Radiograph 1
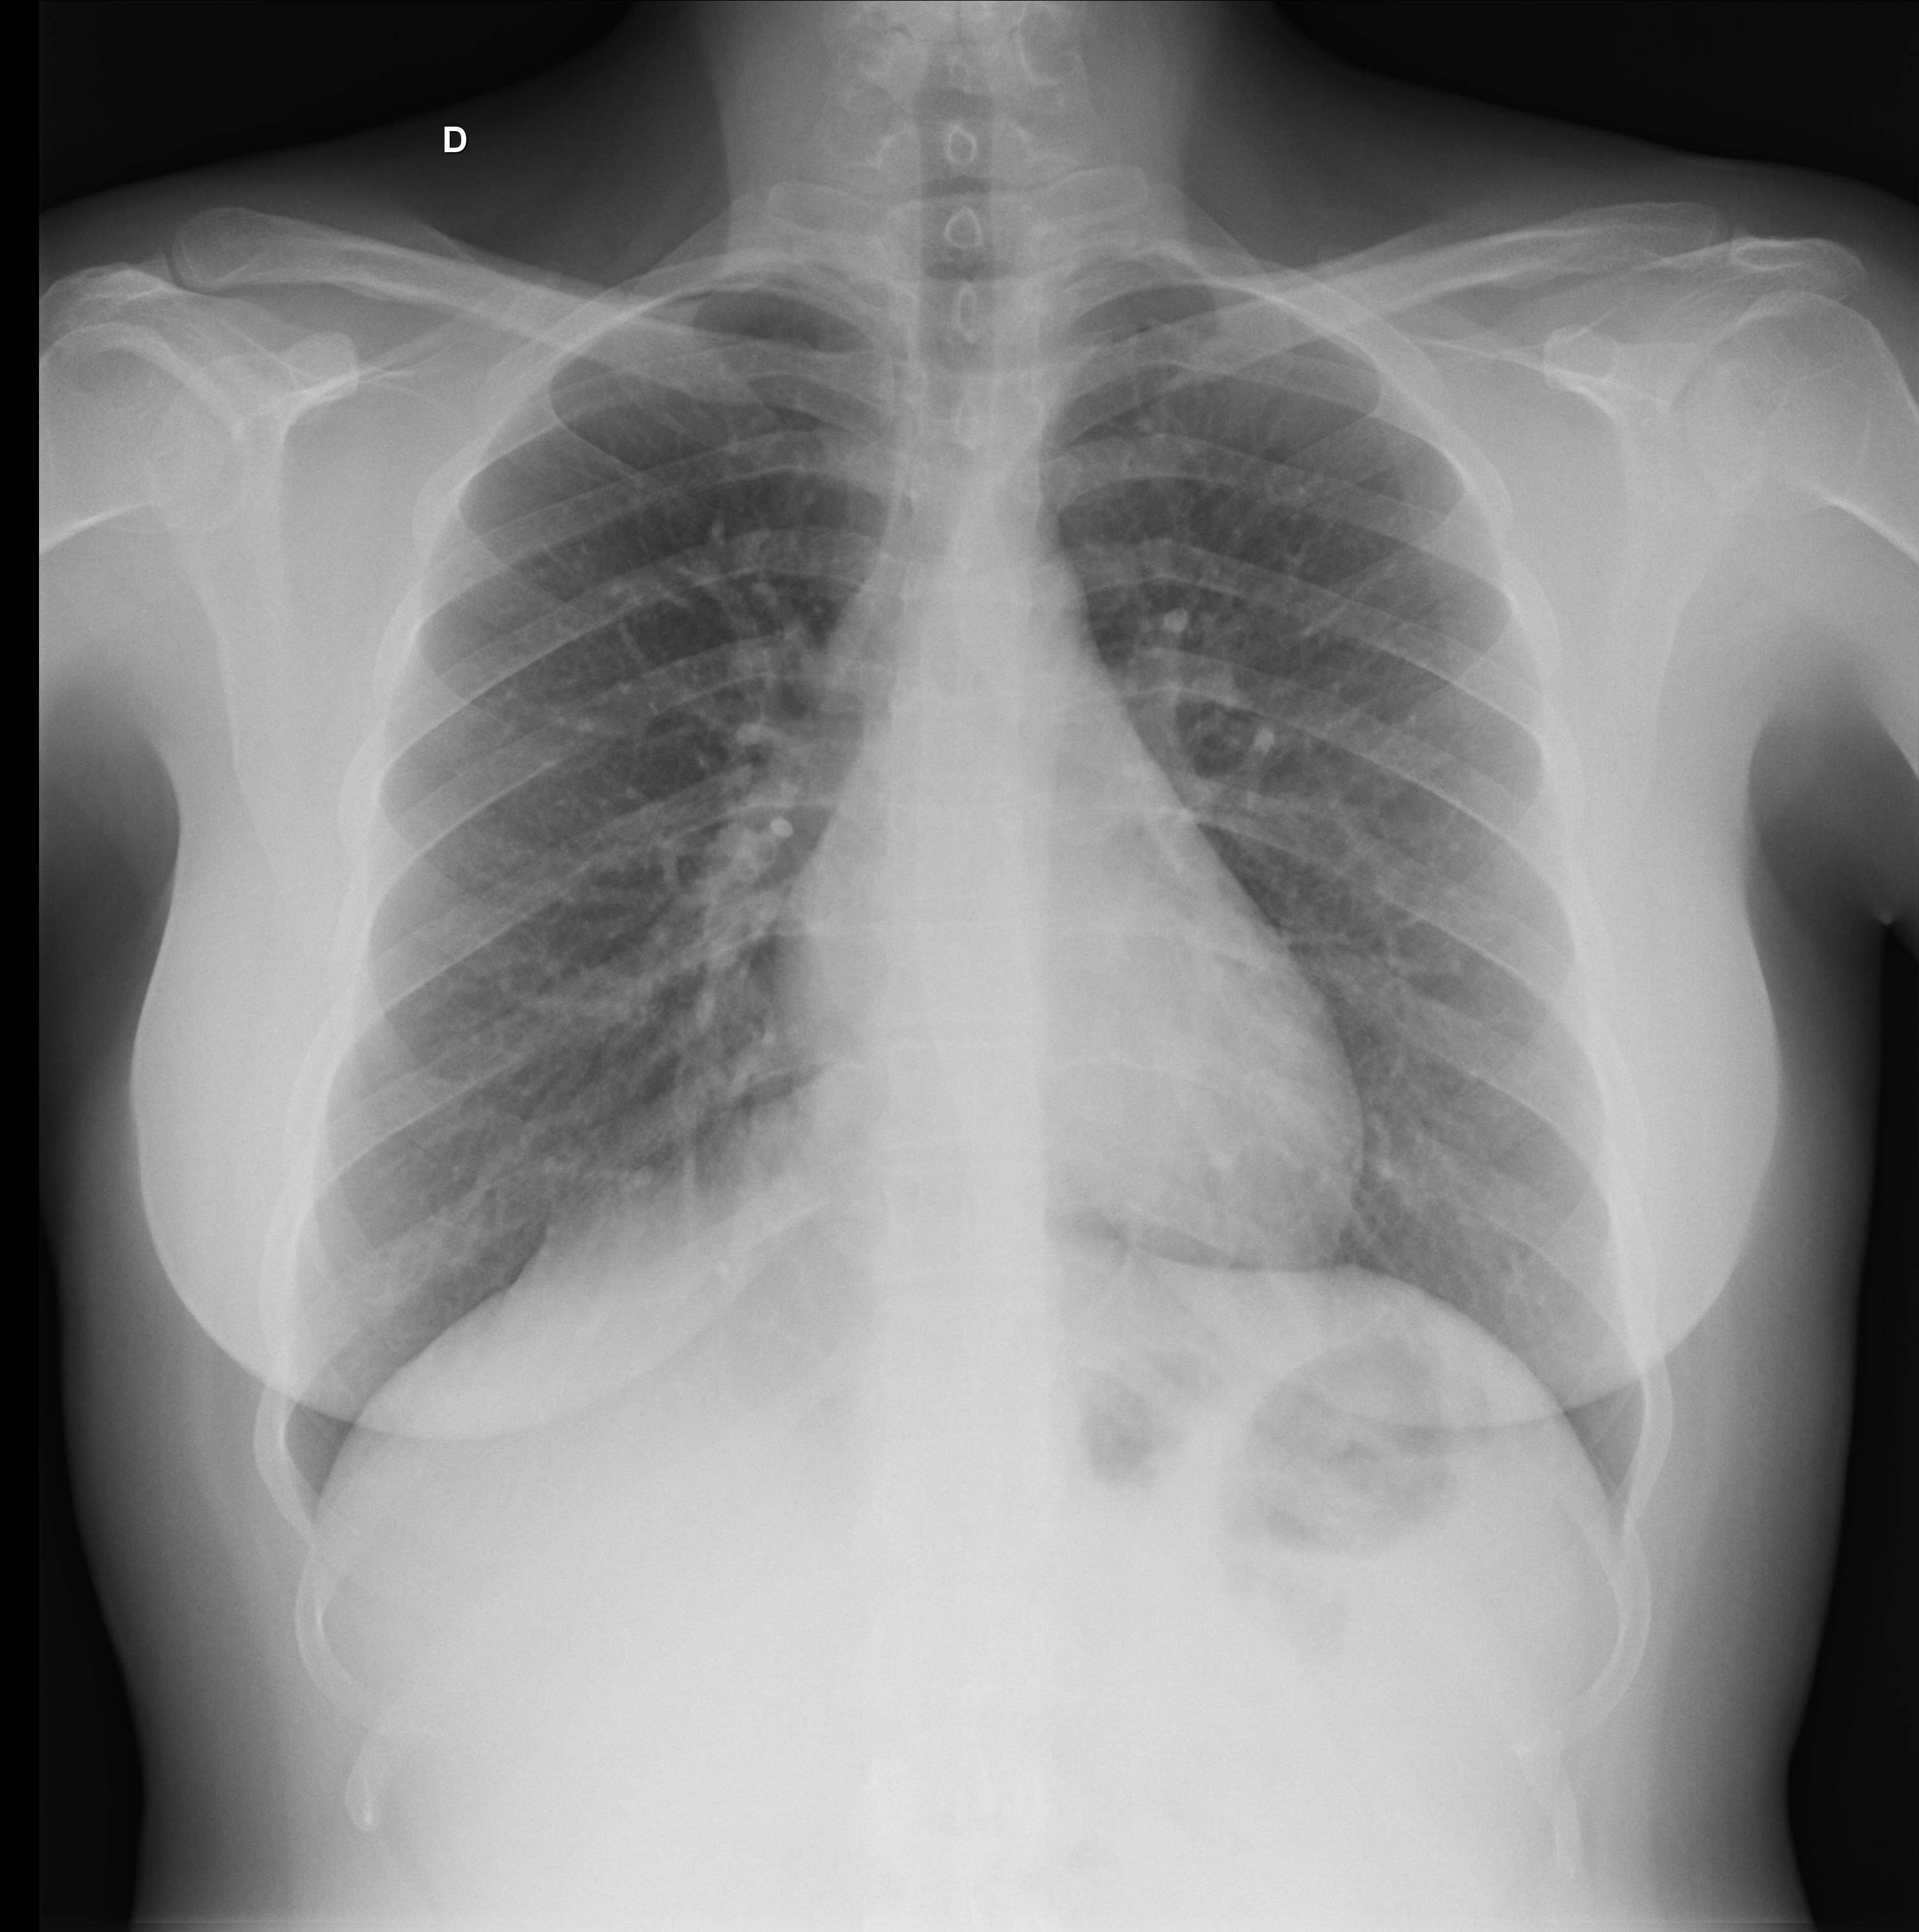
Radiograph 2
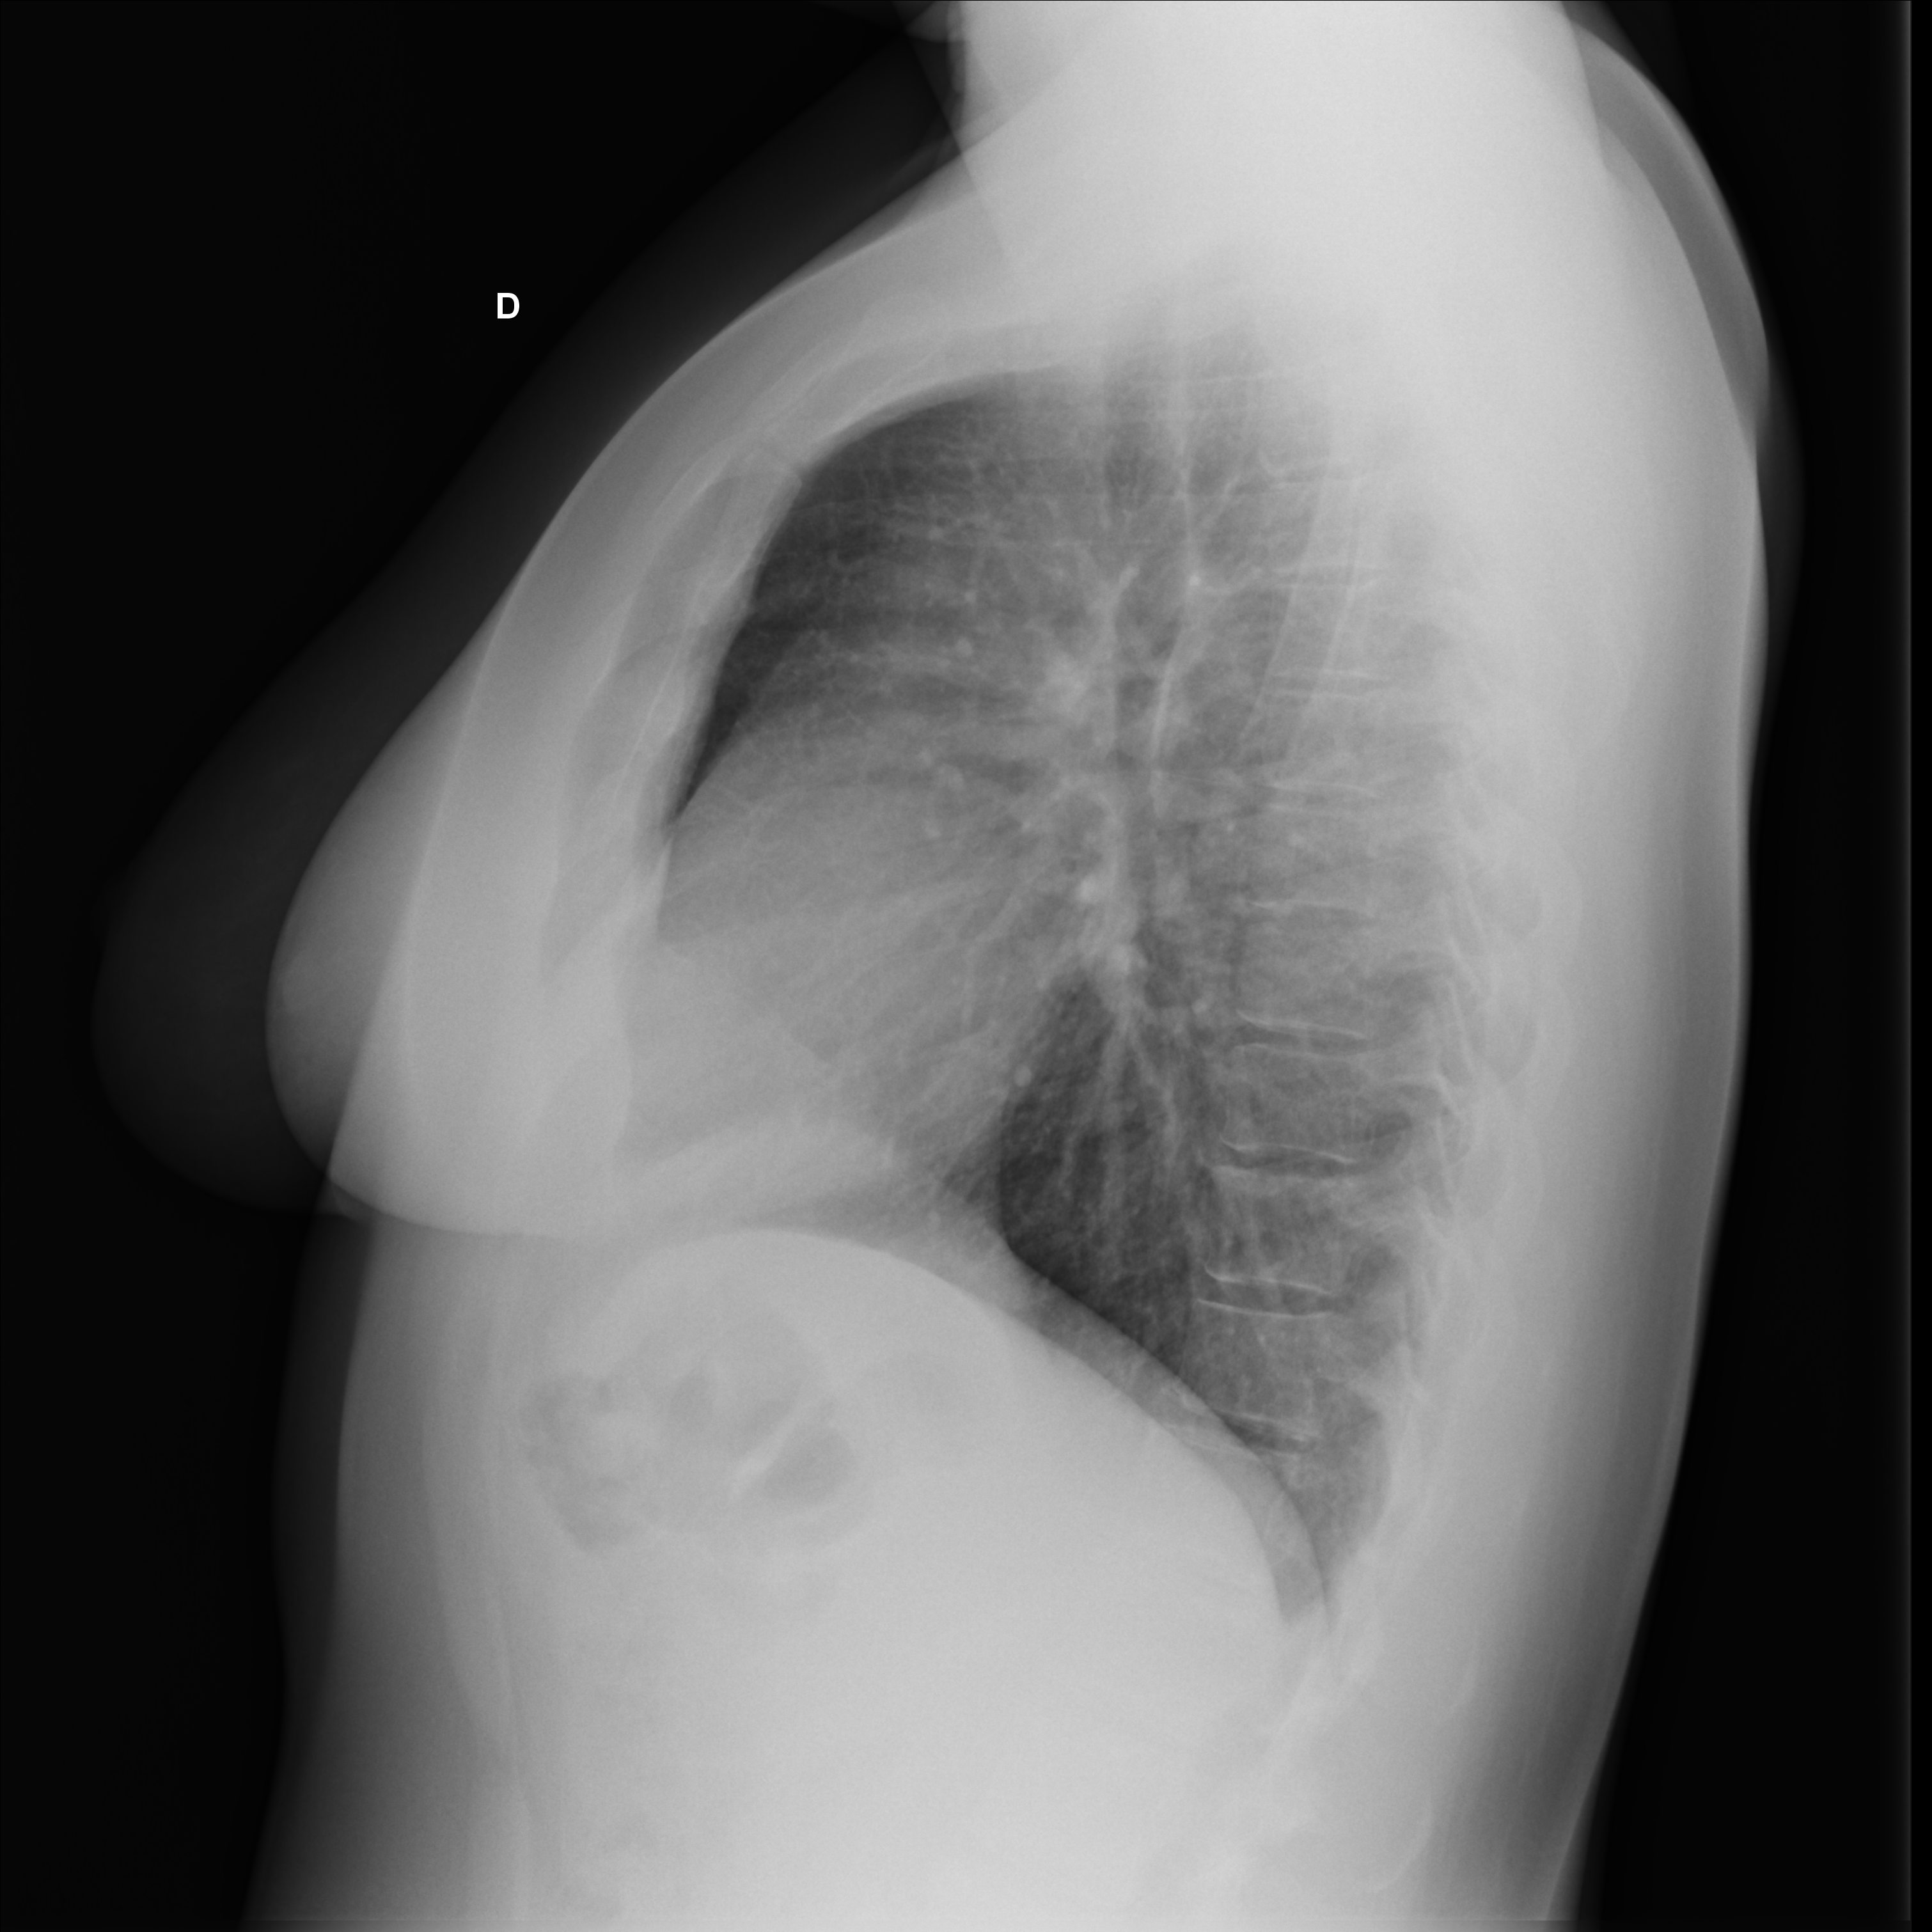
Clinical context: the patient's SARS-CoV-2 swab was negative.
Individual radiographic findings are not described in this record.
Chest X-ray, two images: PA (Radiograph 1), lateral (Radiograph 2).
According to the record, there is no apparent lung pathology.